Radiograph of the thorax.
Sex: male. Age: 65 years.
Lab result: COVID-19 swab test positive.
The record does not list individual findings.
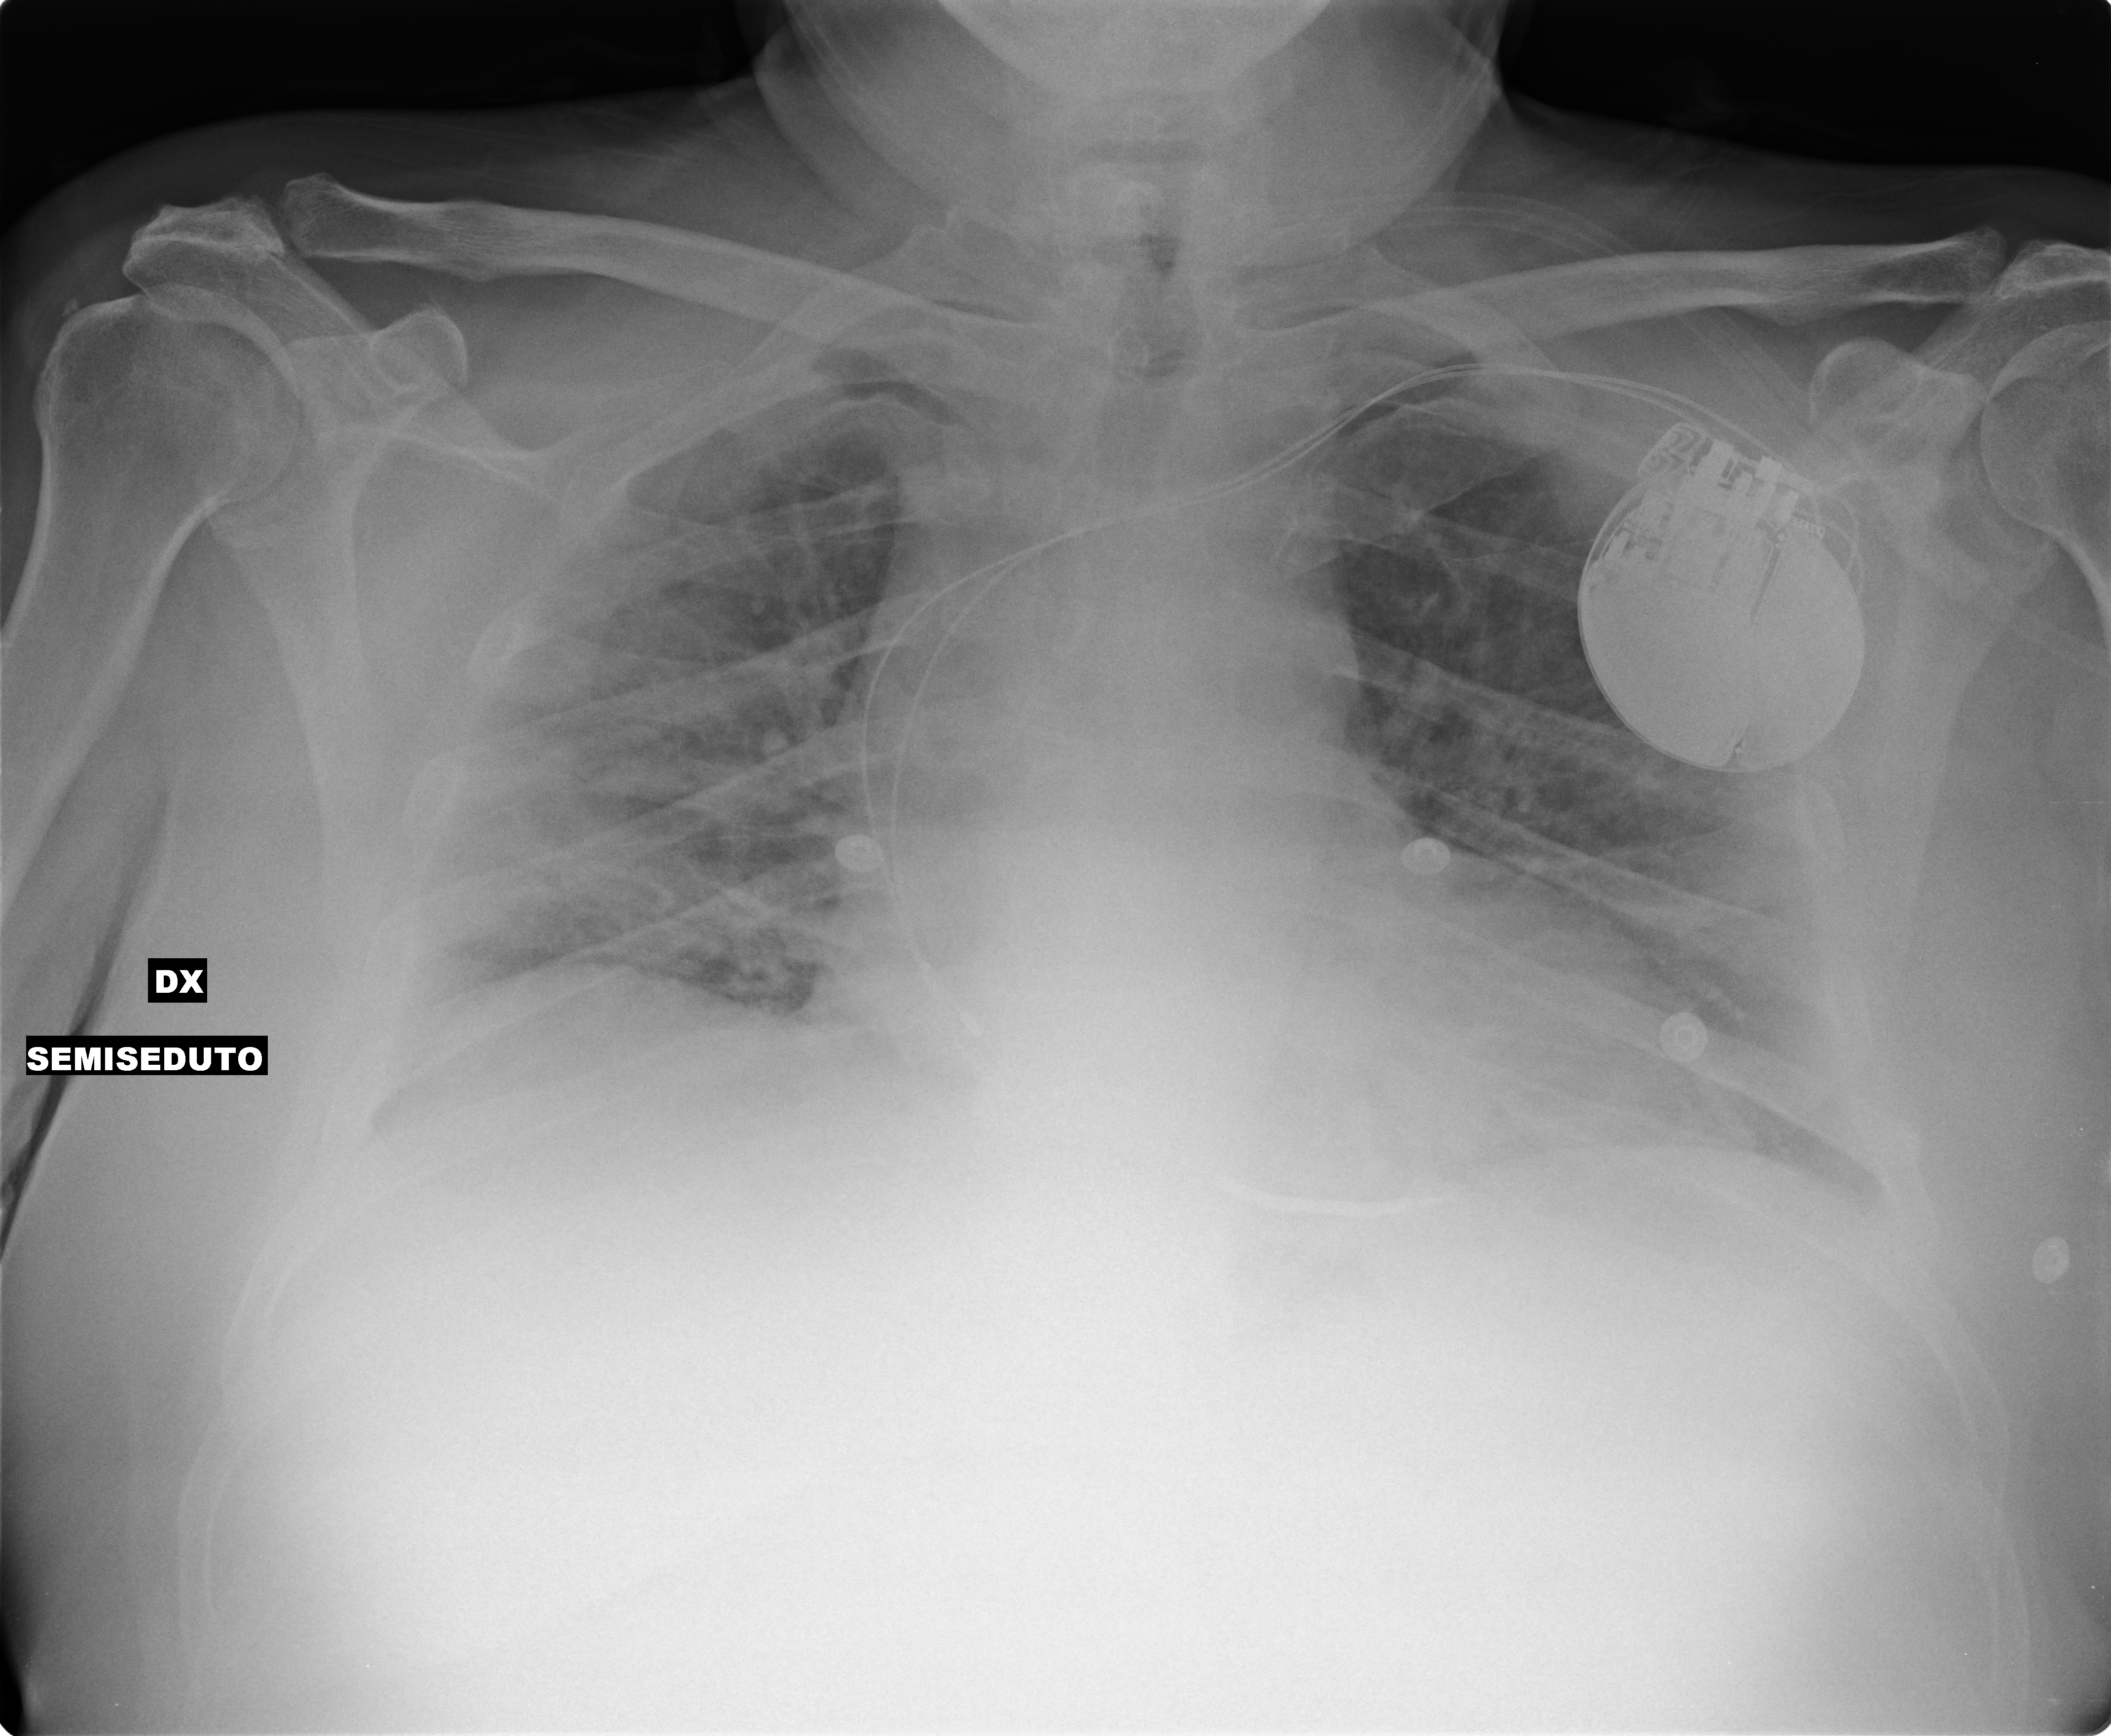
The examination was labelled abnormal by radiologists.